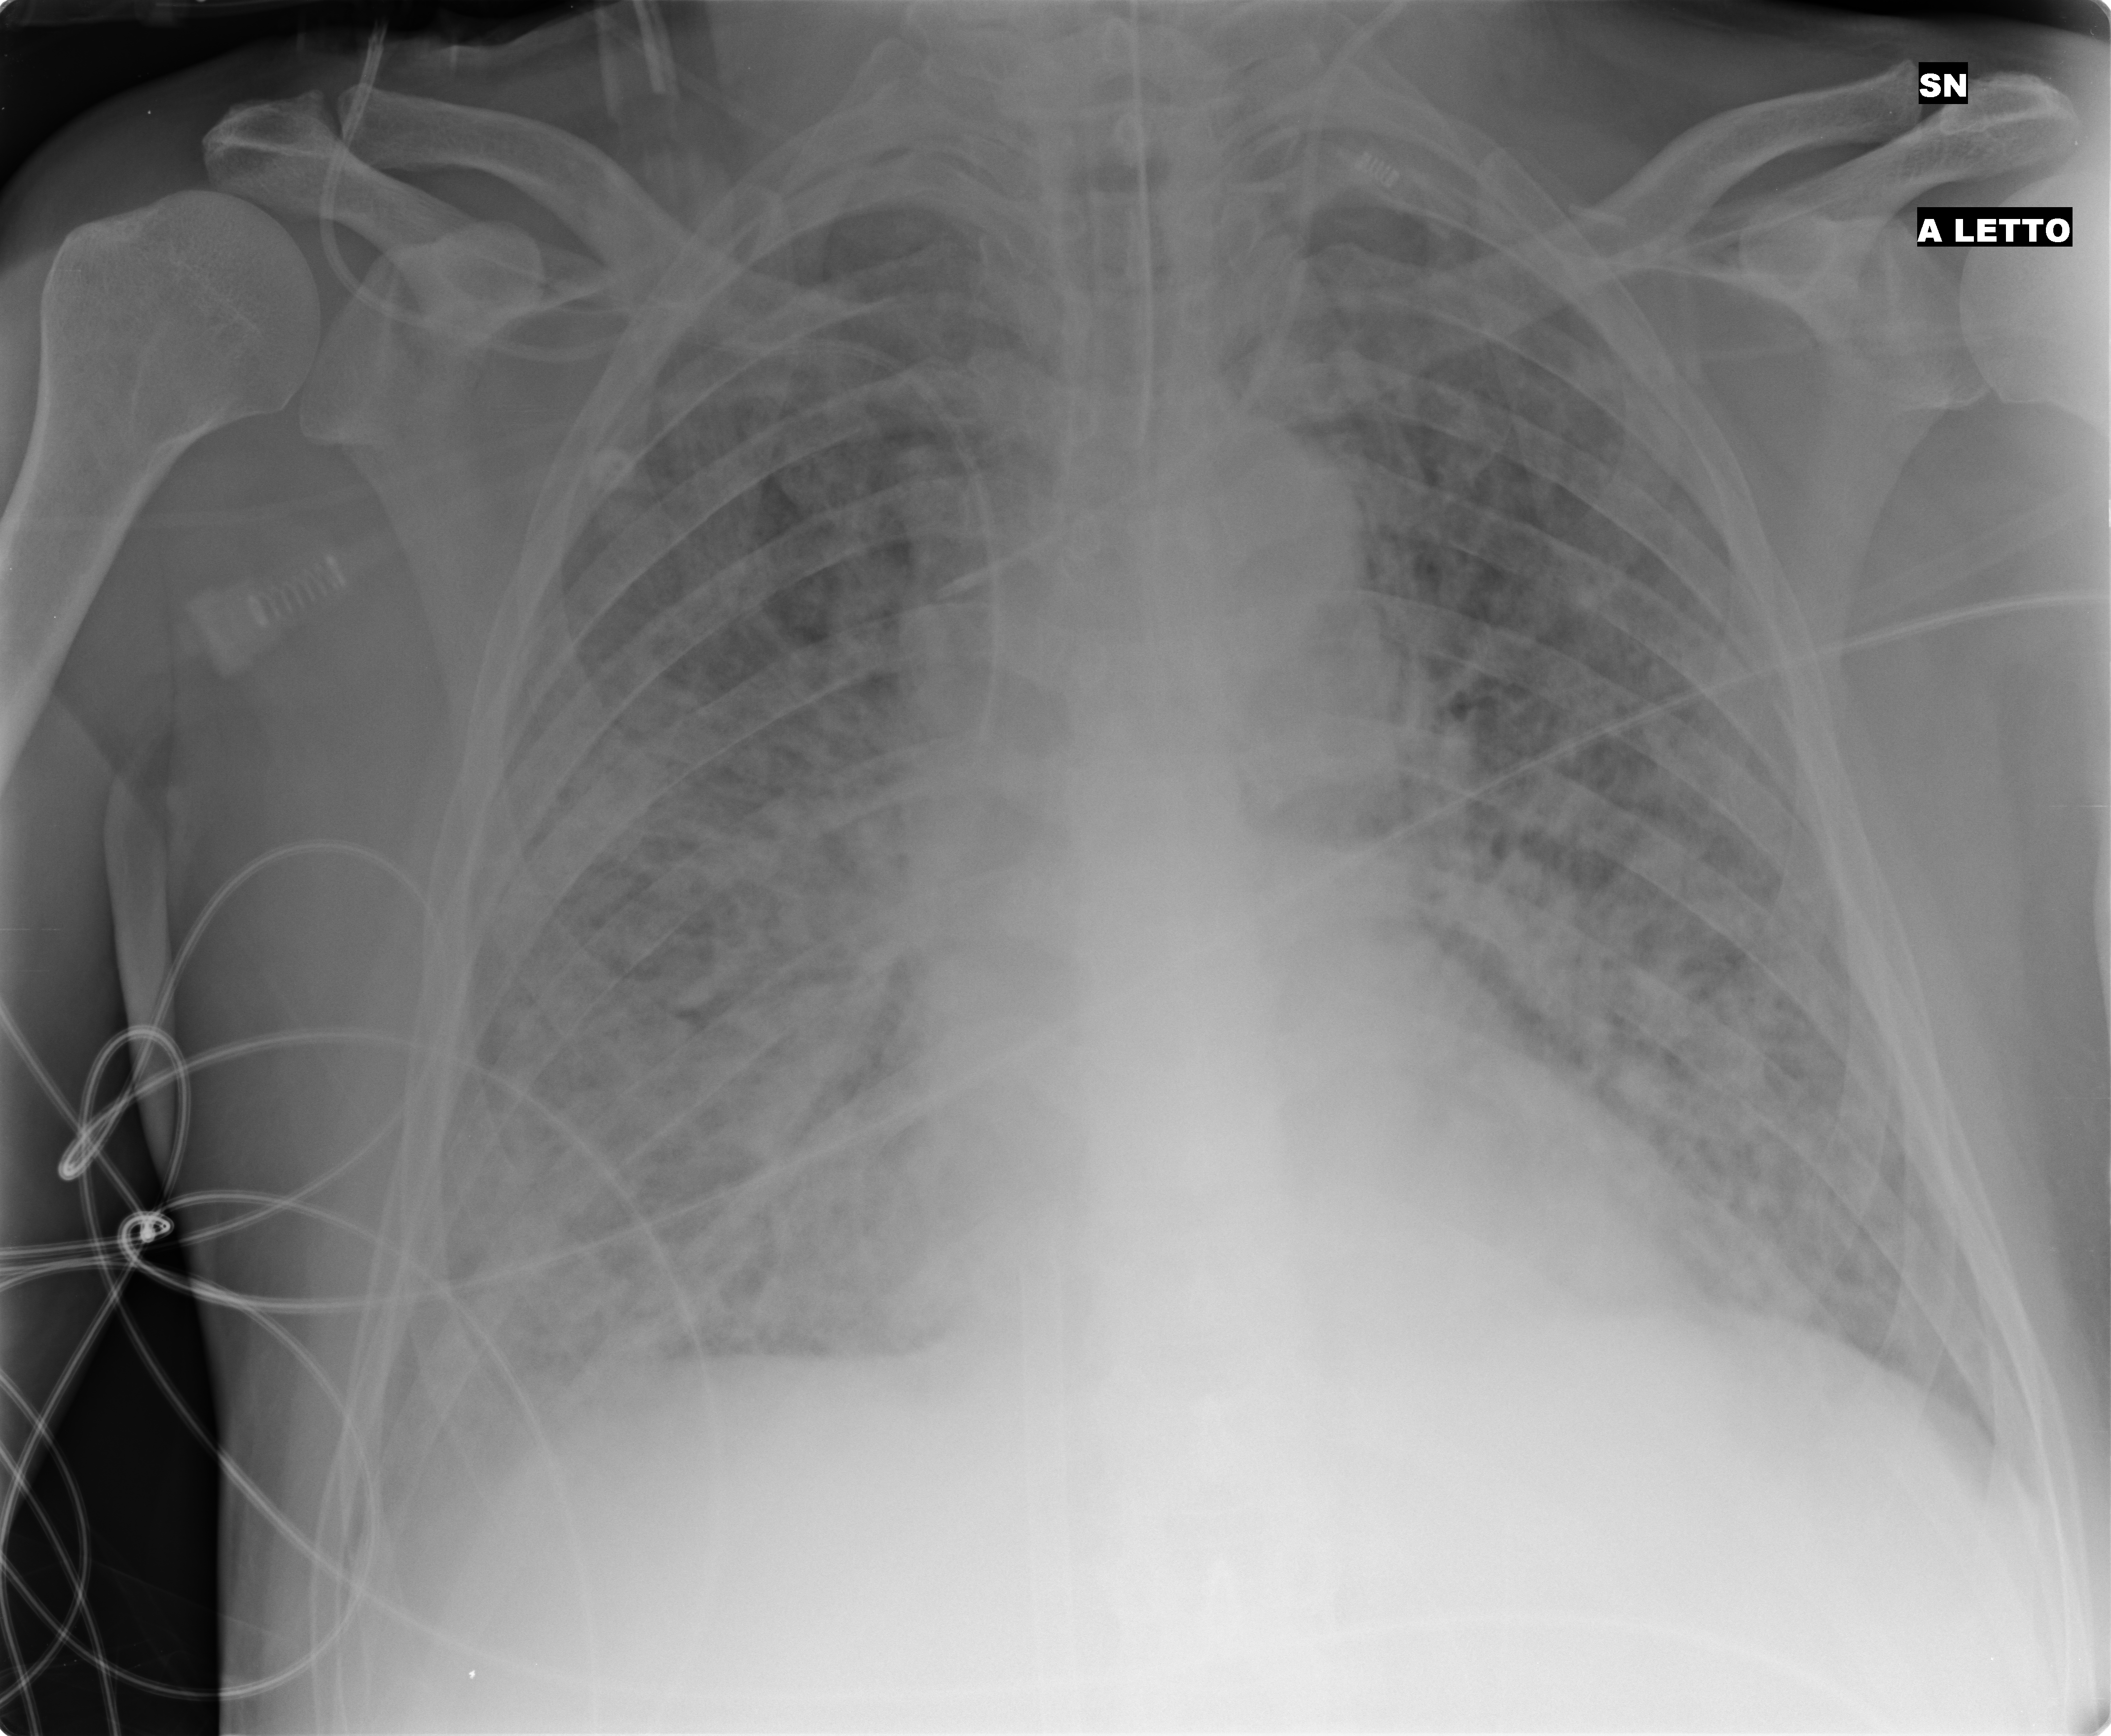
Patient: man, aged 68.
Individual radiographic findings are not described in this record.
Plain film of the chest.
Laboratory testing of a nasopharyngeal swab was positive for SARS-CoV-2.
Radiologists recorded an abnormal finding.